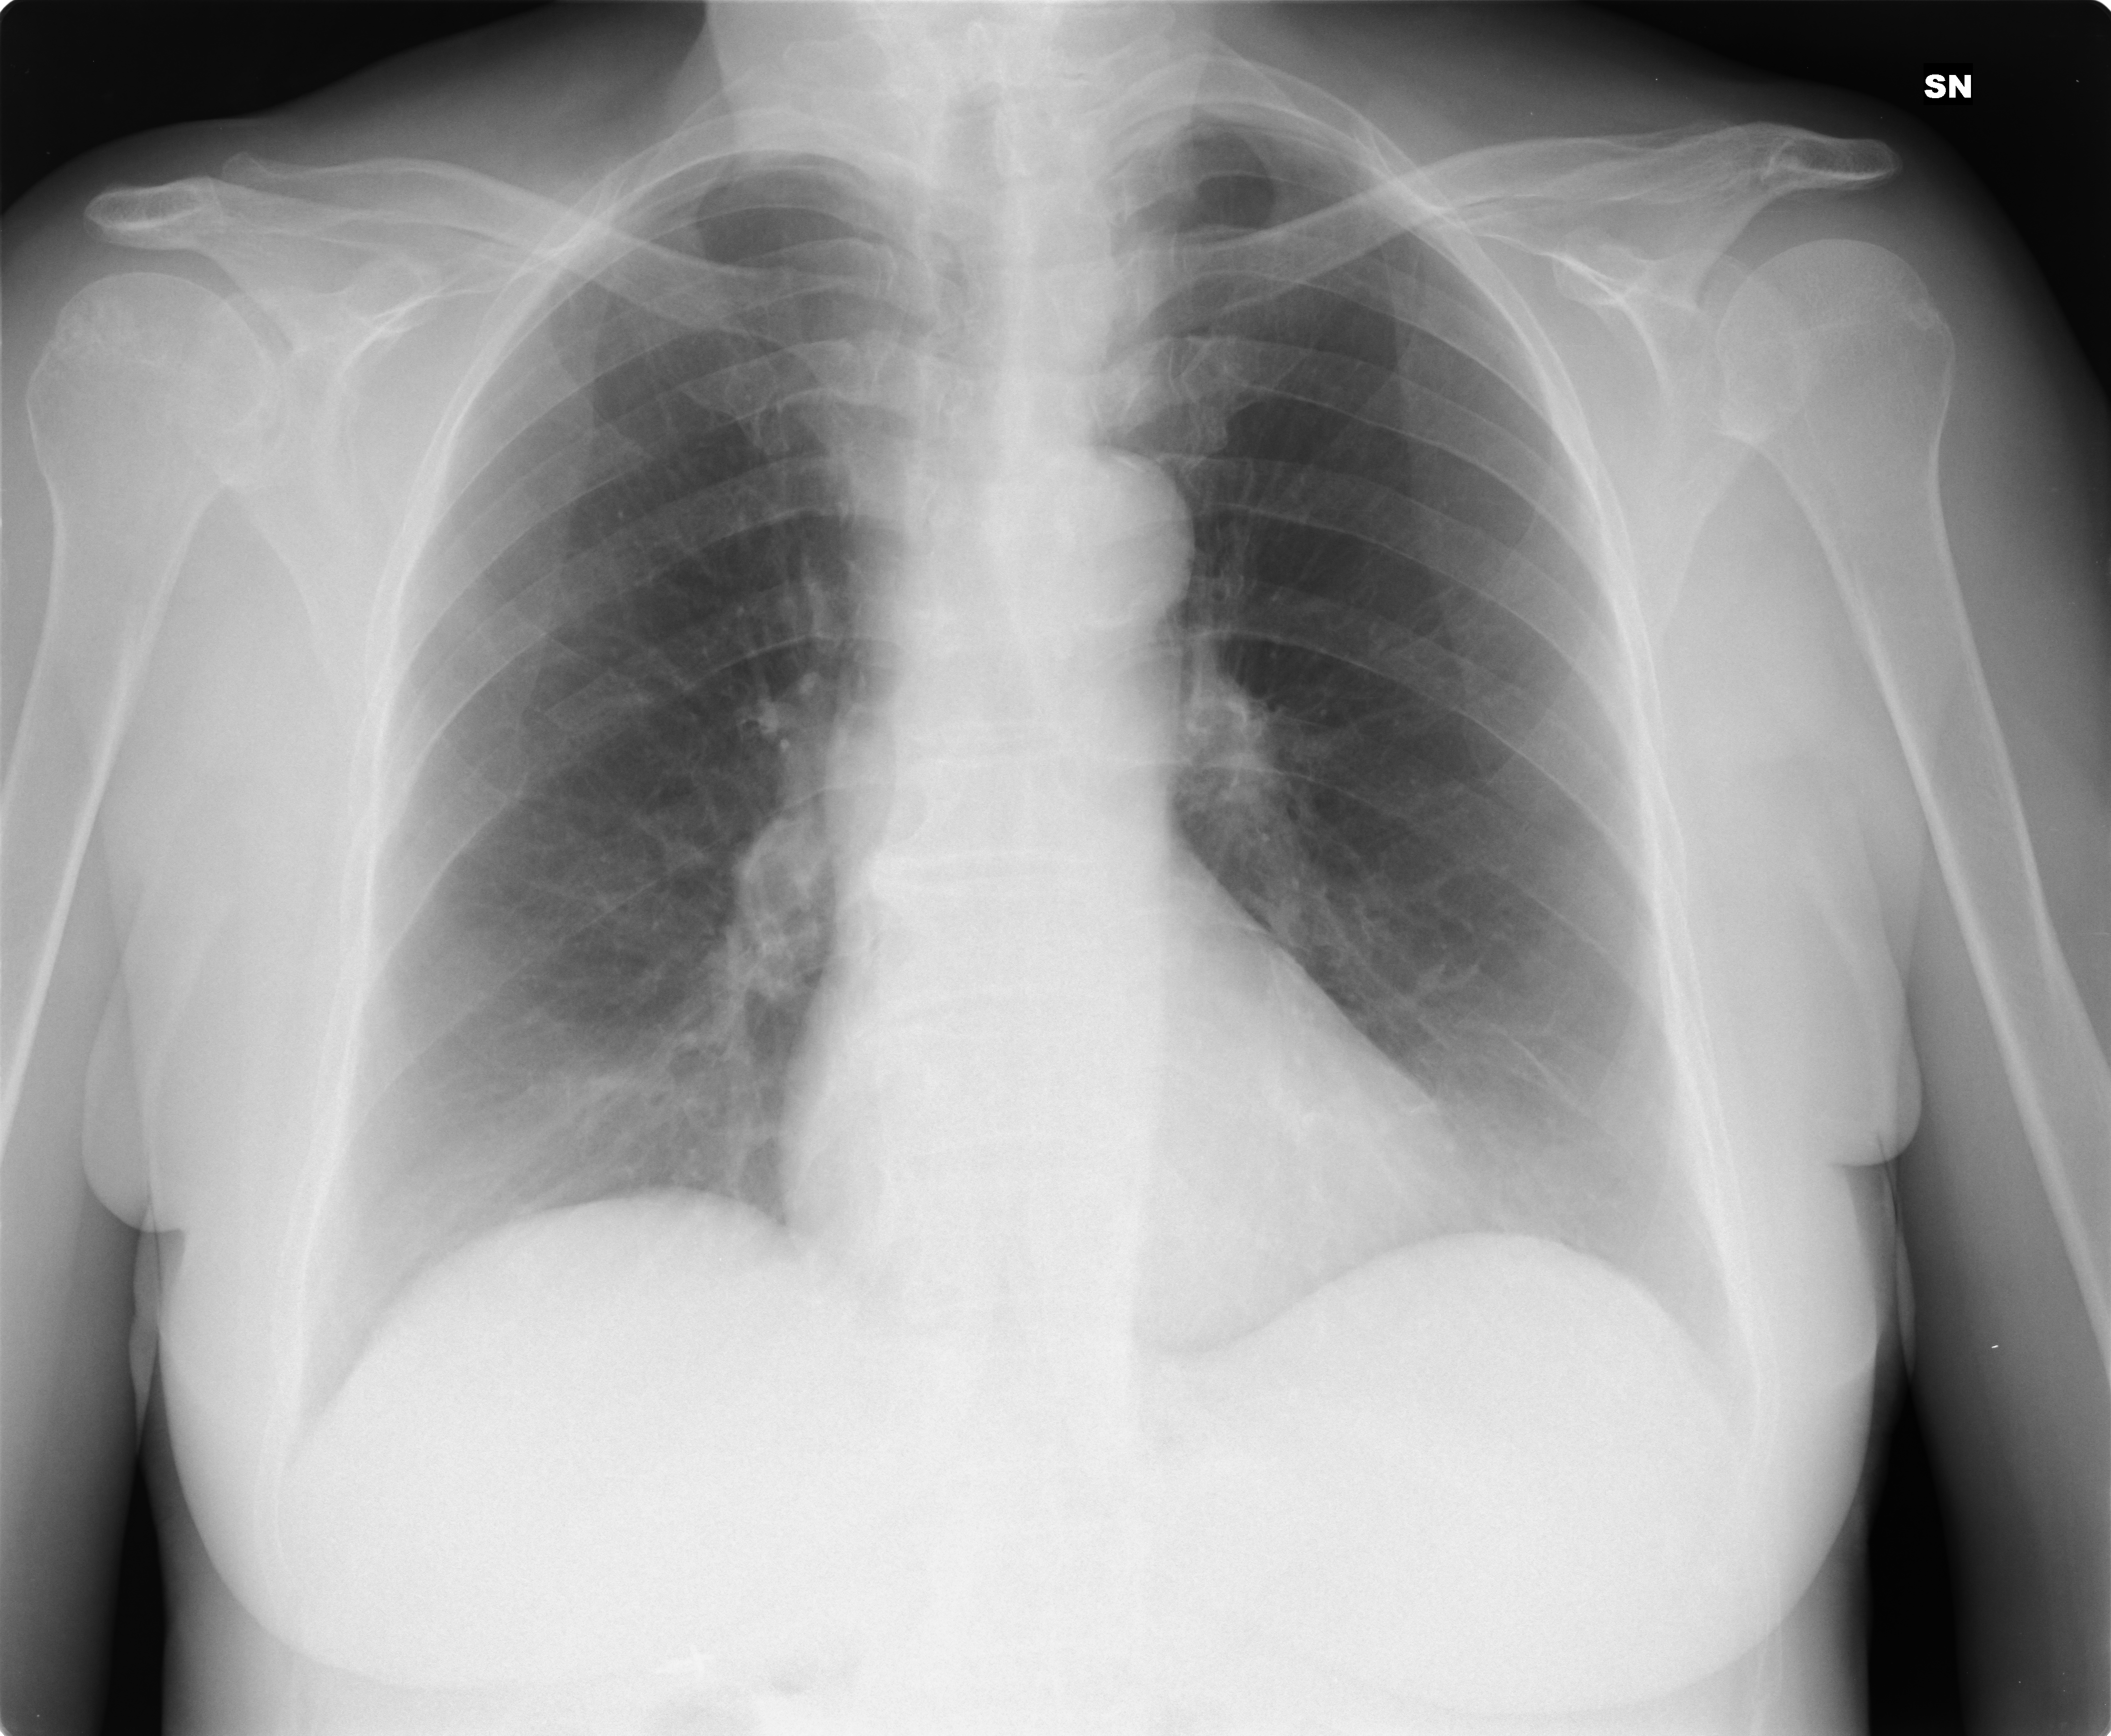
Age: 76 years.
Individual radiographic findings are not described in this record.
Examination: chest radiograph
Sex: female
Radiologist review: no apparent lung pathology
COVID-19 swab: negative